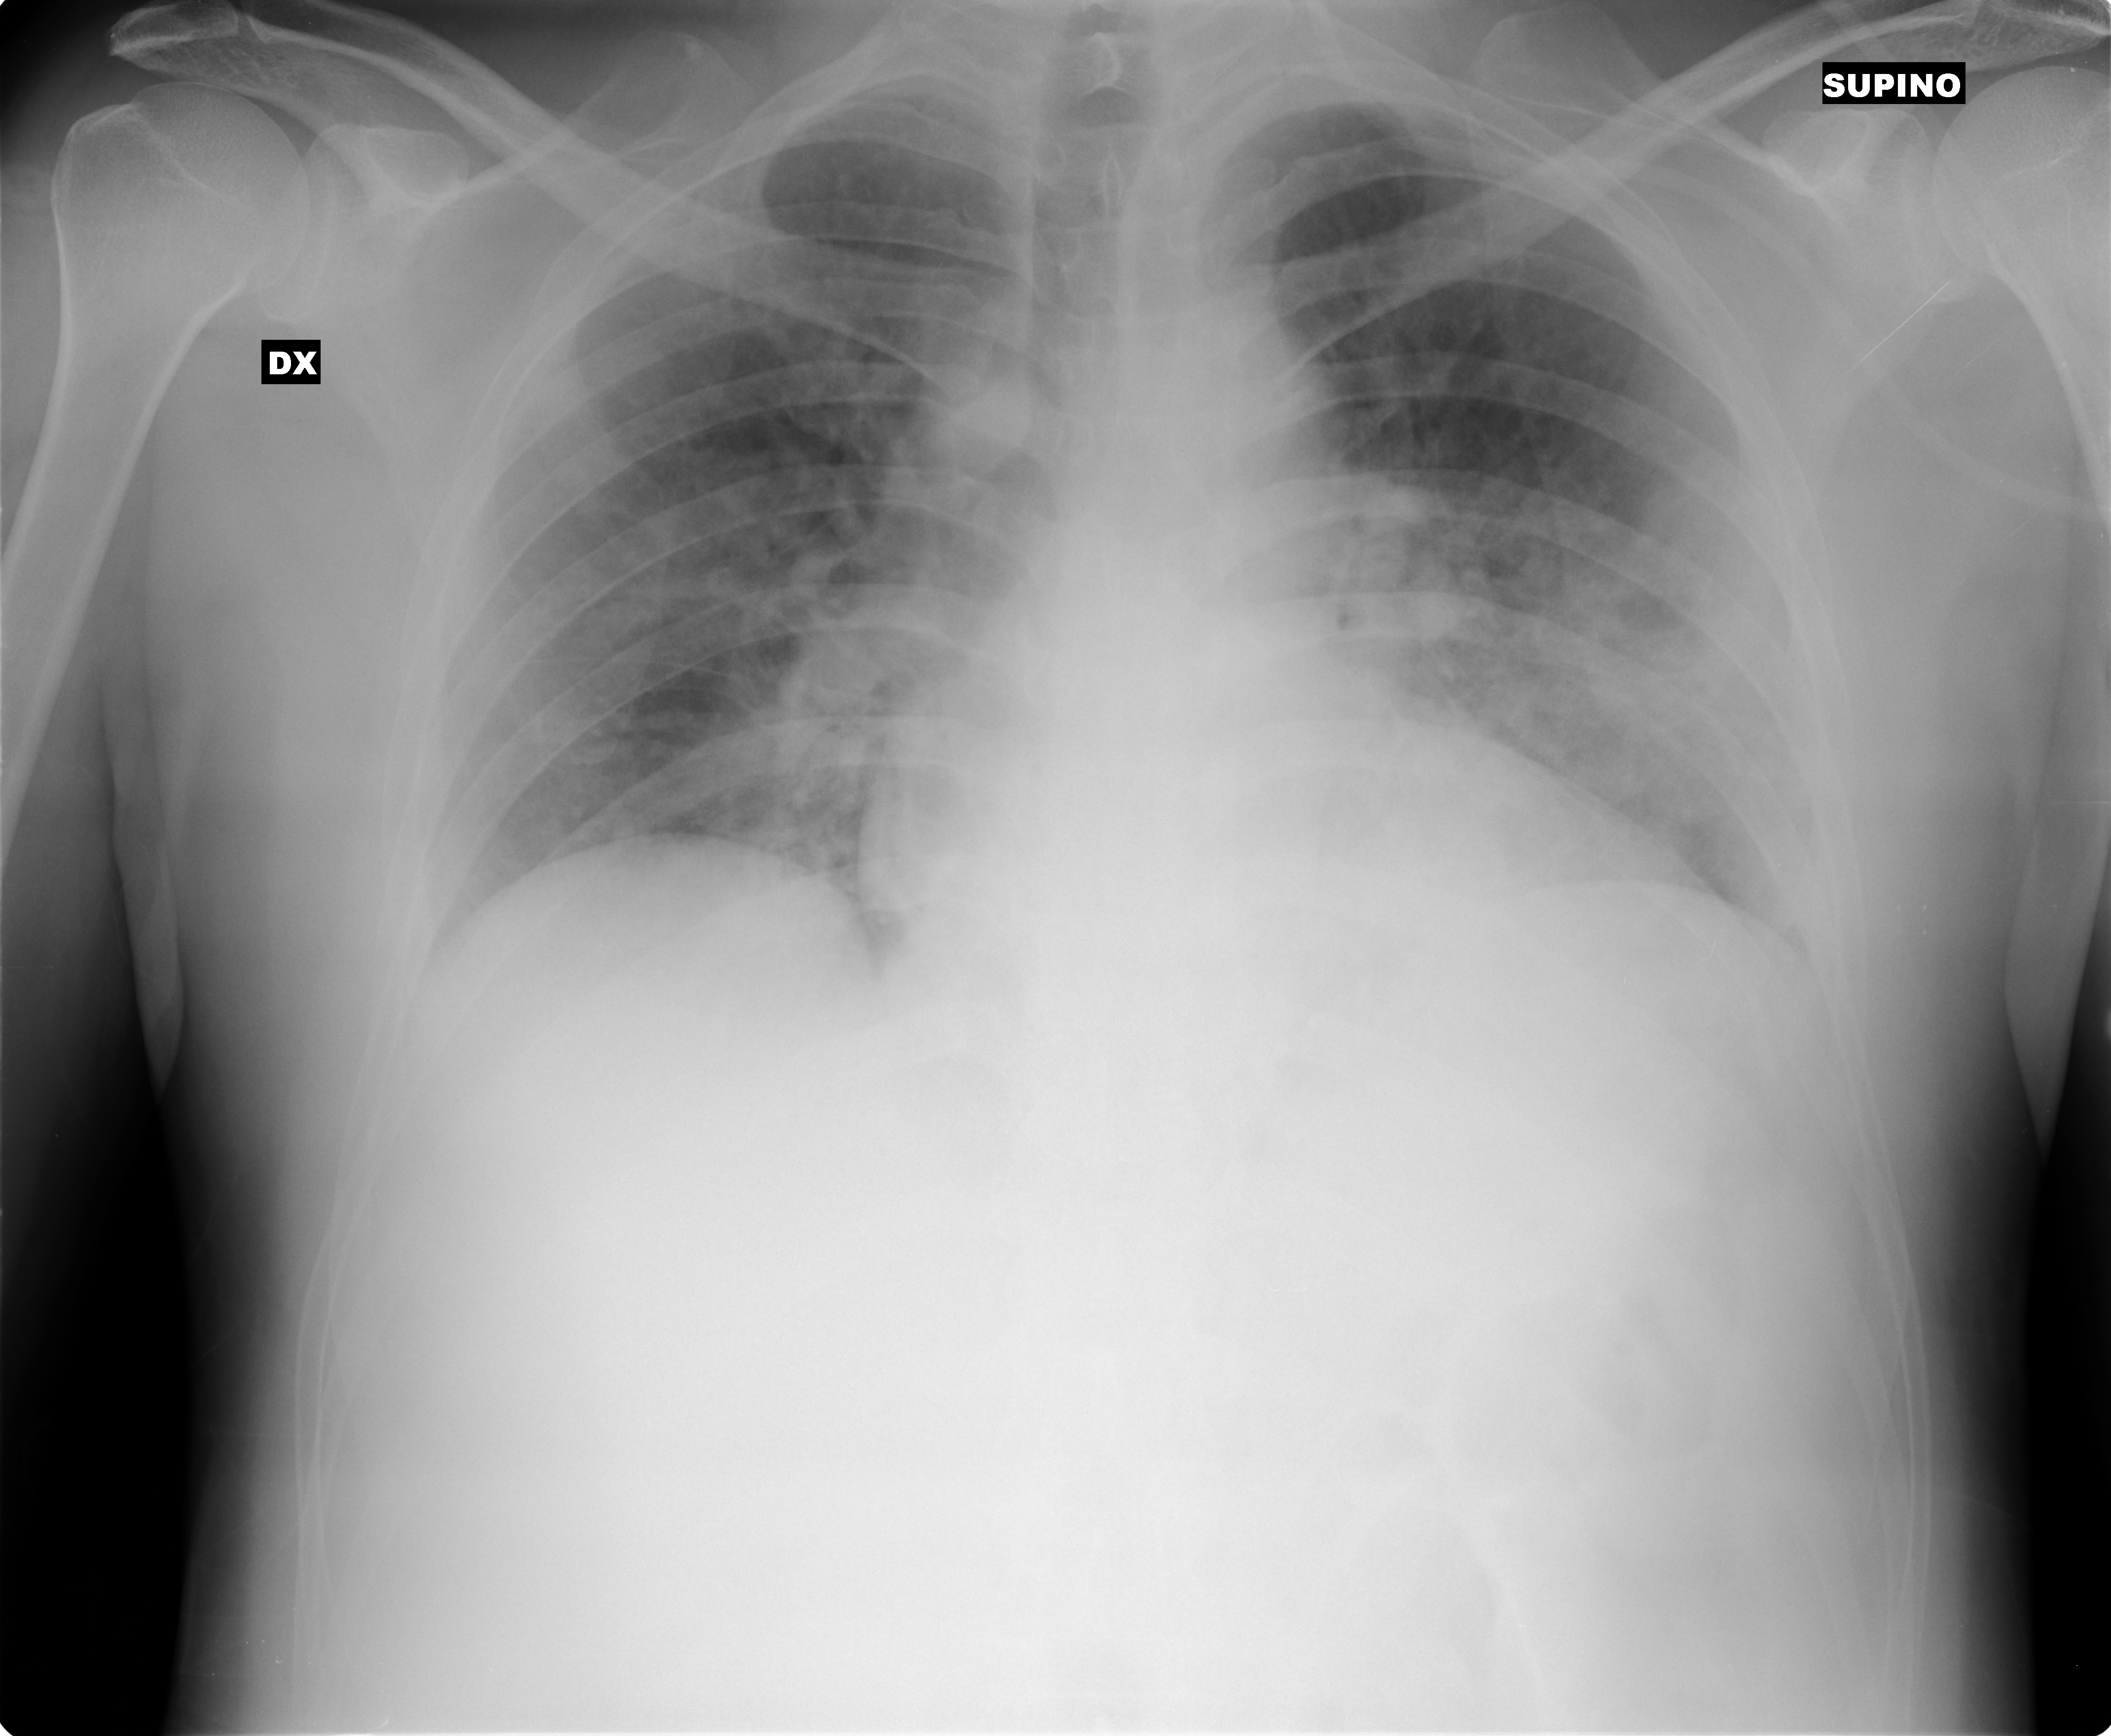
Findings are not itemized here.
Examination: chest radiograph
Sex: male
COVID-19 swab: positive
Radiologist review: radiological finding recorded